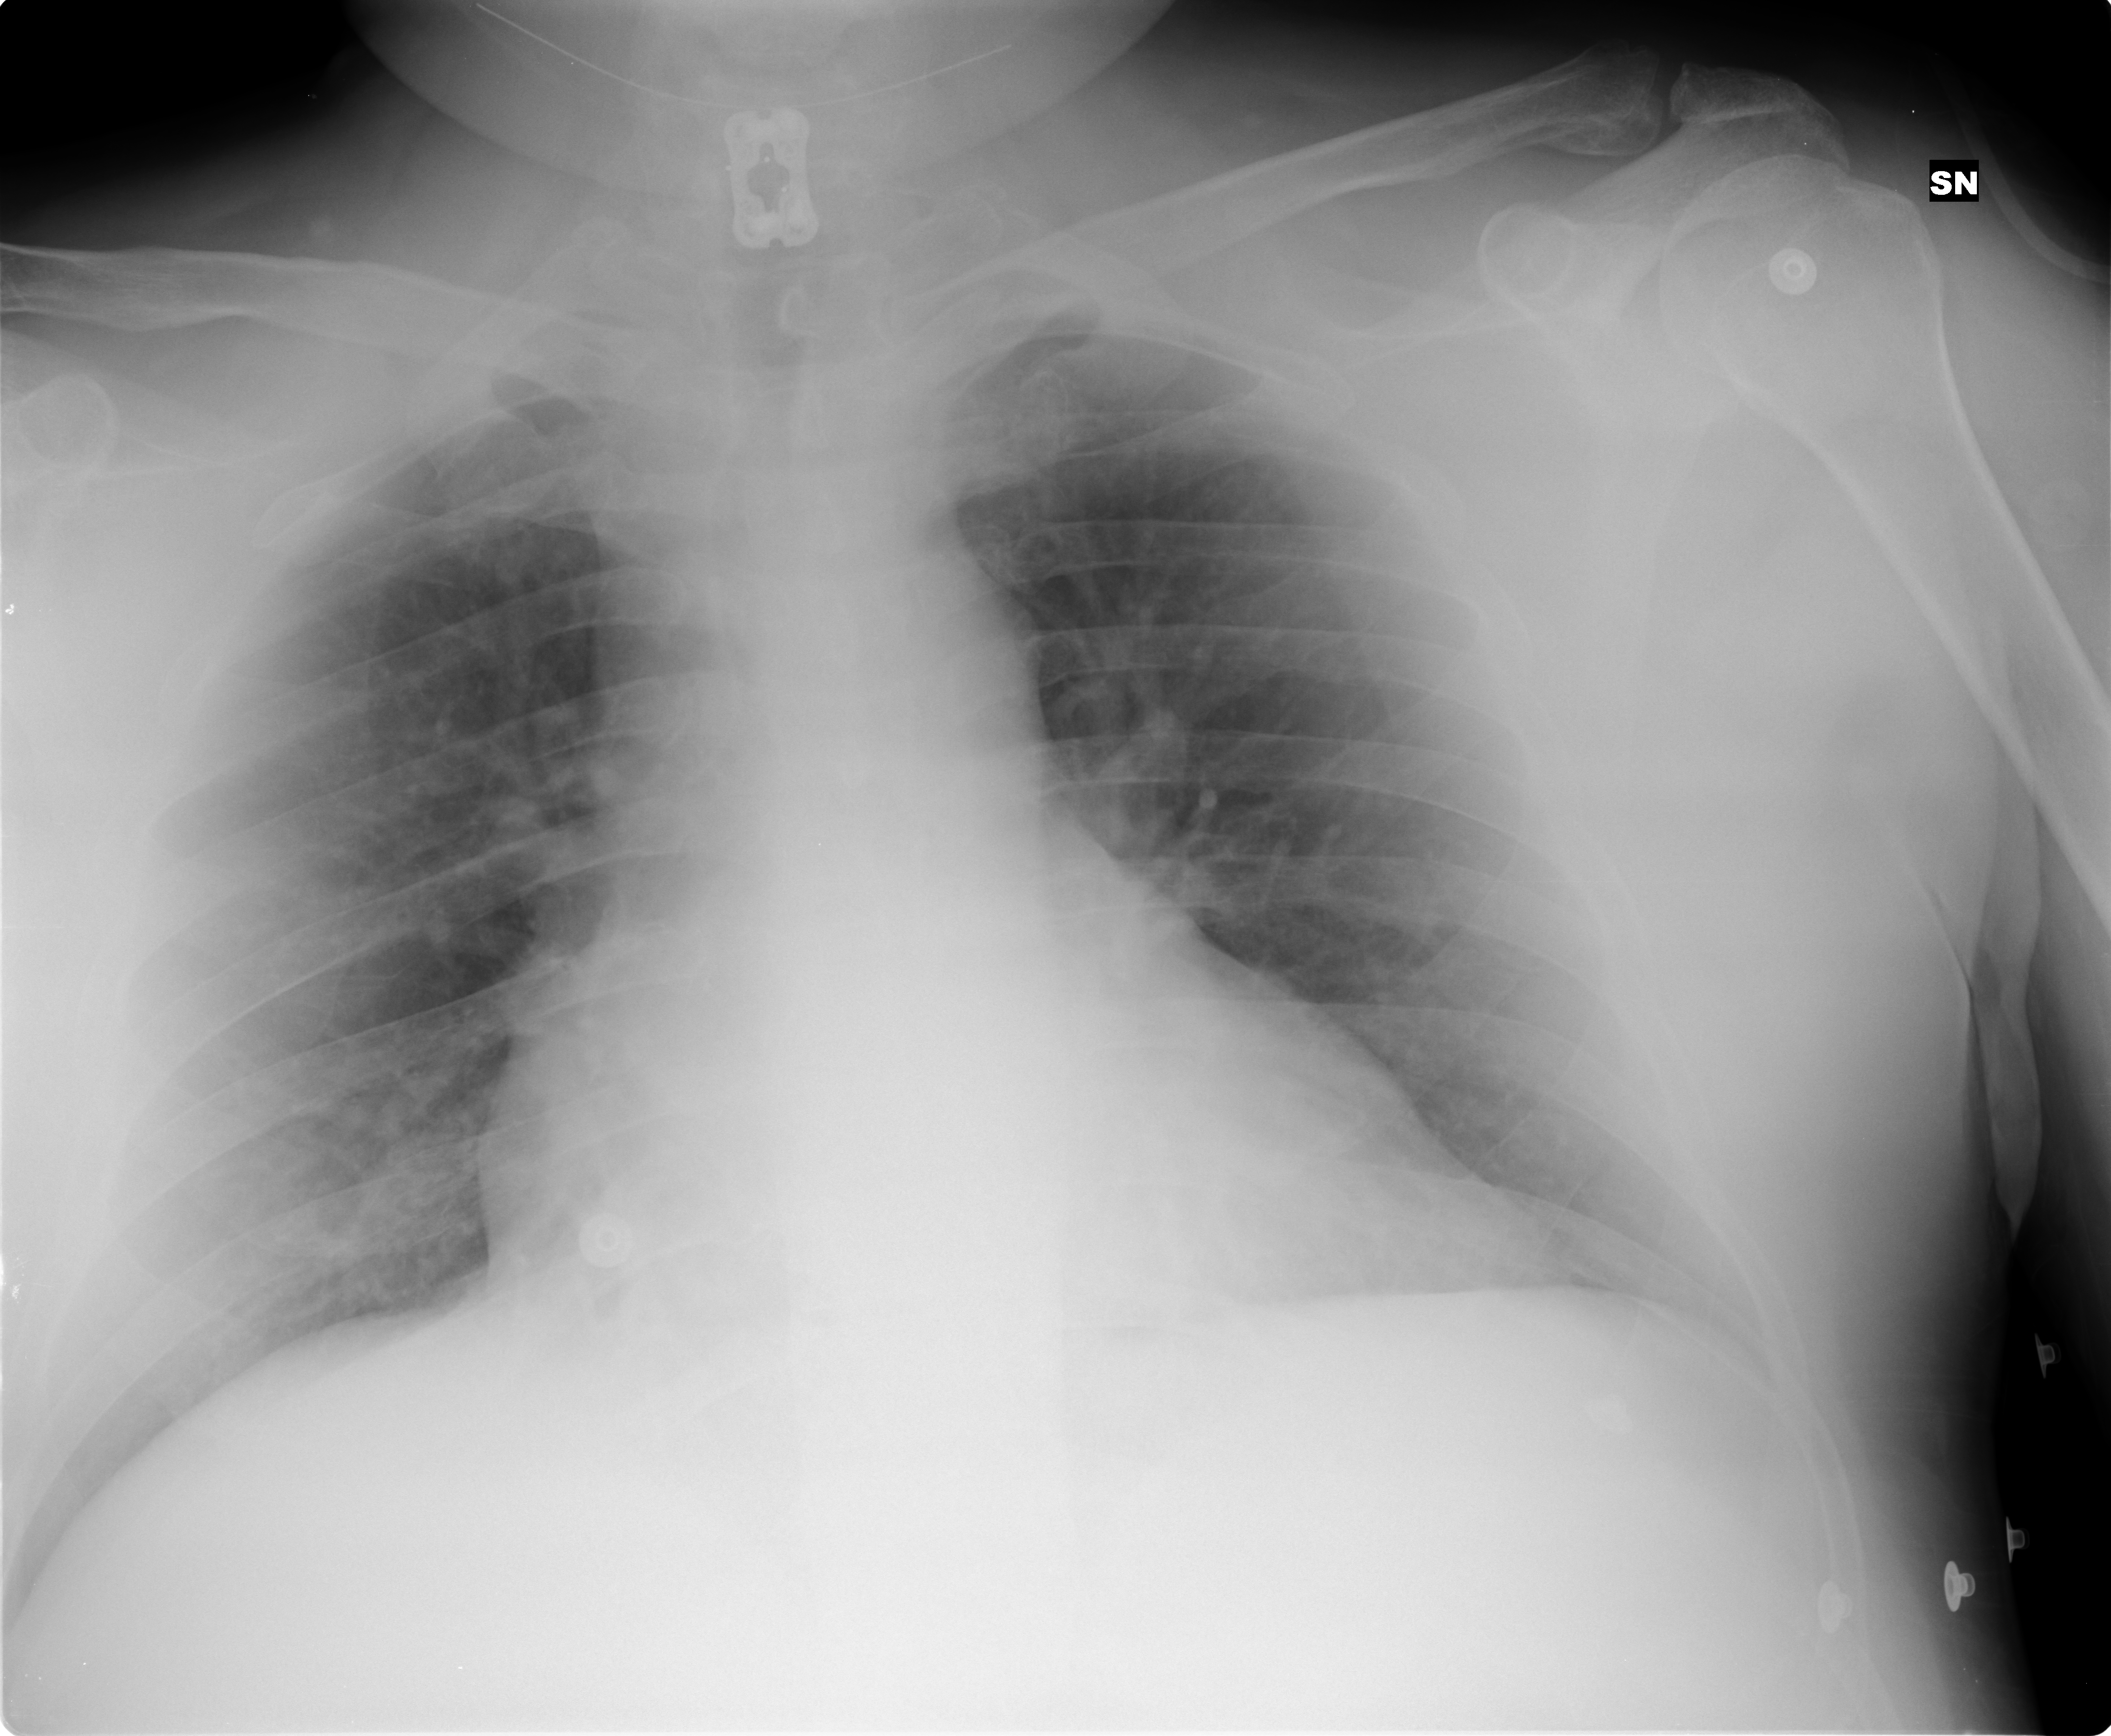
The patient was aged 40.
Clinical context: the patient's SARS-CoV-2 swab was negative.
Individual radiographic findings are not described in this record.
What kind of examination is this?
Radiograph of the thorax.
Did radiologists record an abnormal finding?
No. Radiologists recorded no apparent lung abnormality.